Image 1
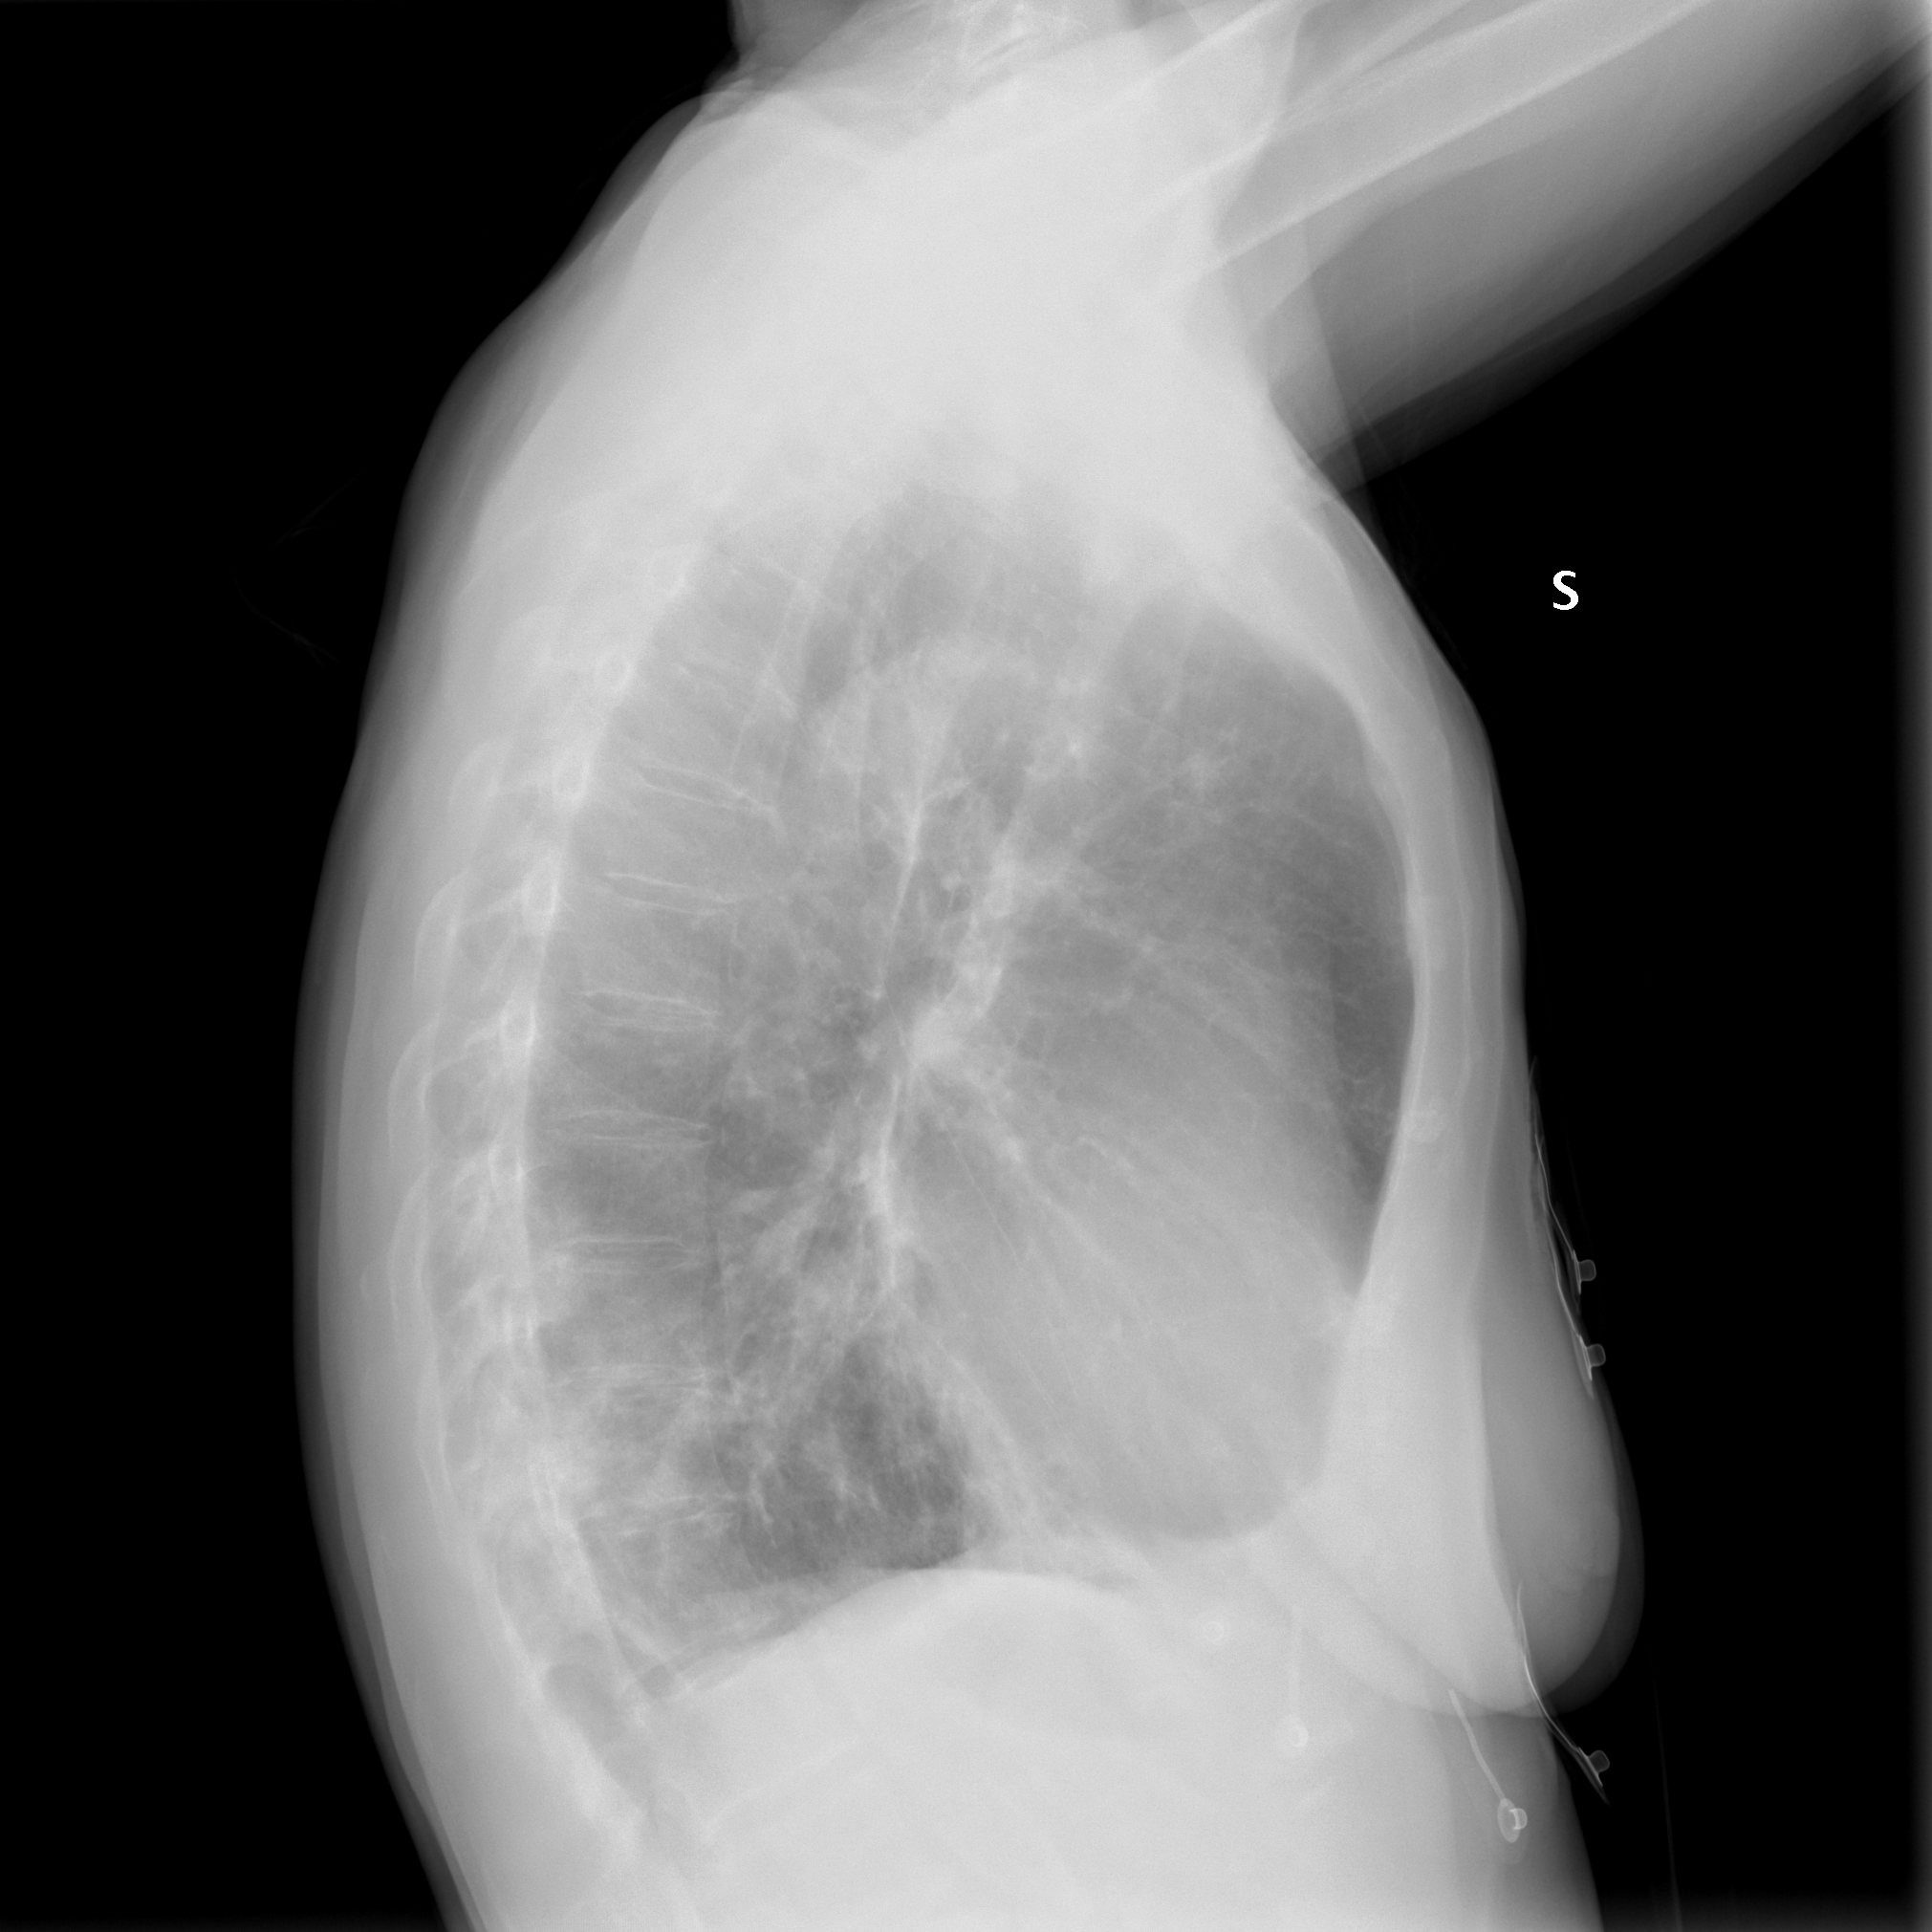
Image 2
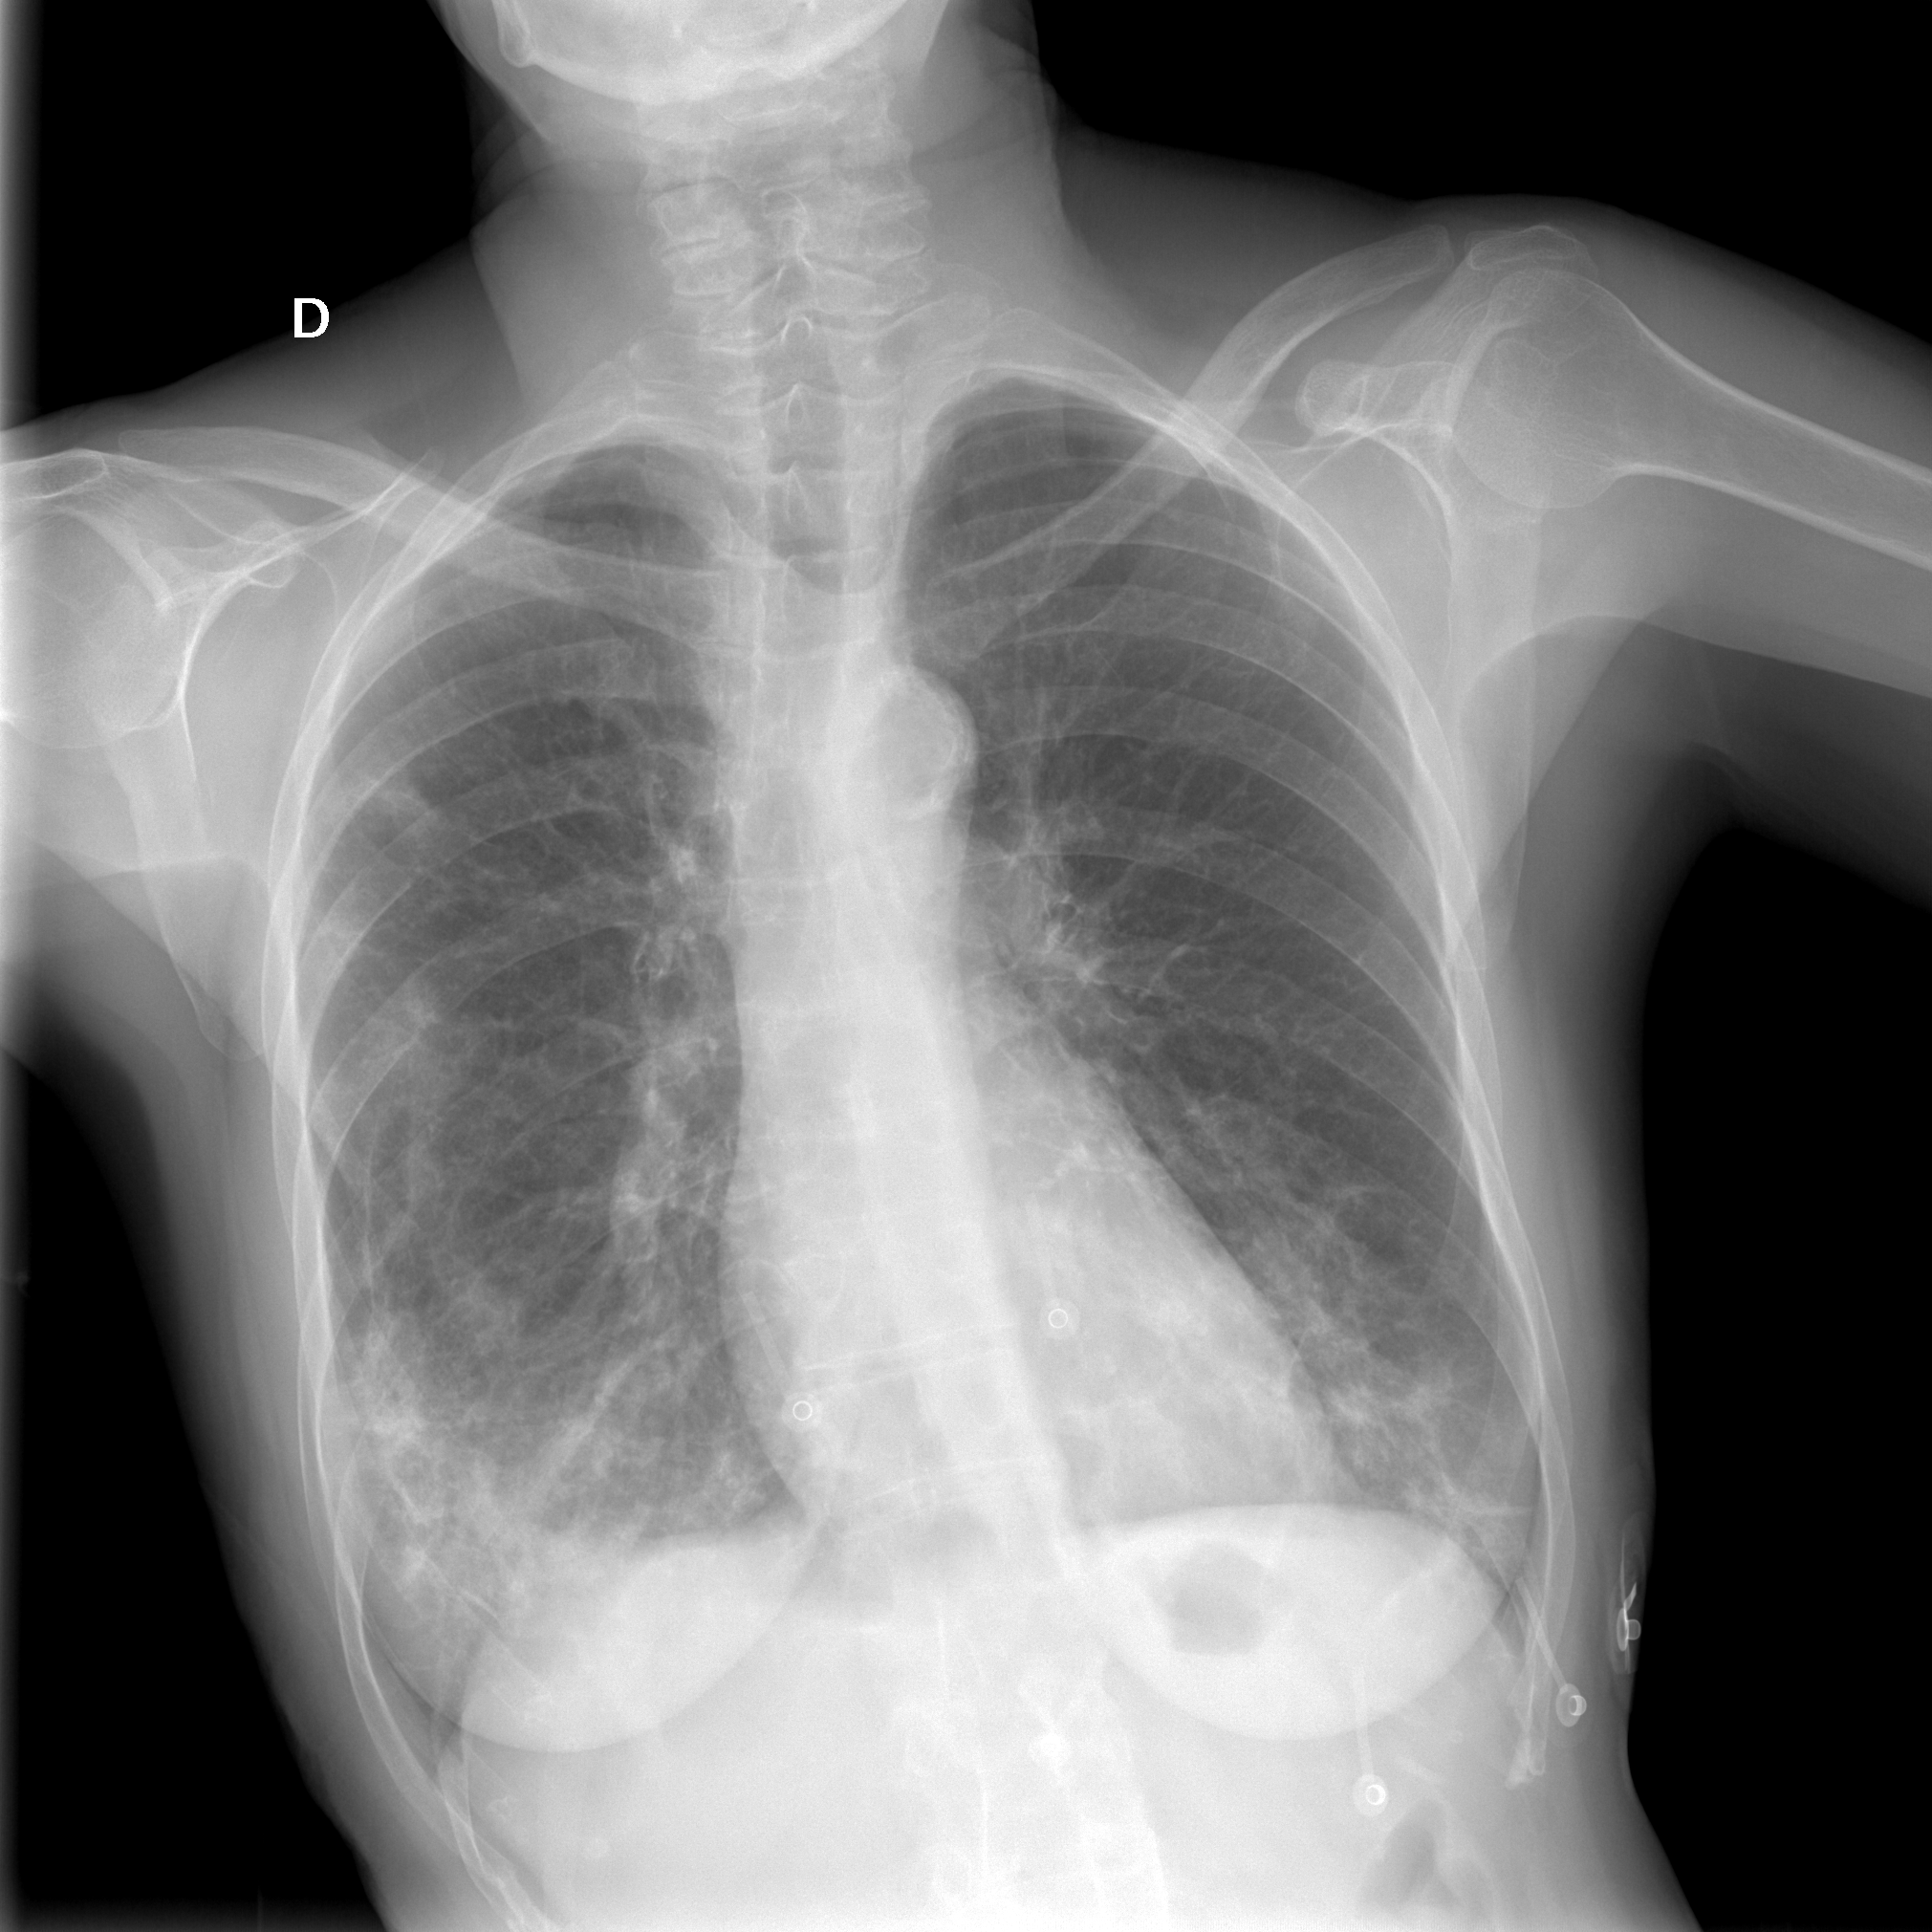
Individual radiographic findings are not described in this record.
Two chest X-rays of the same patient, taken in one examination.
The patient's COVID-19 swab test came back positive.